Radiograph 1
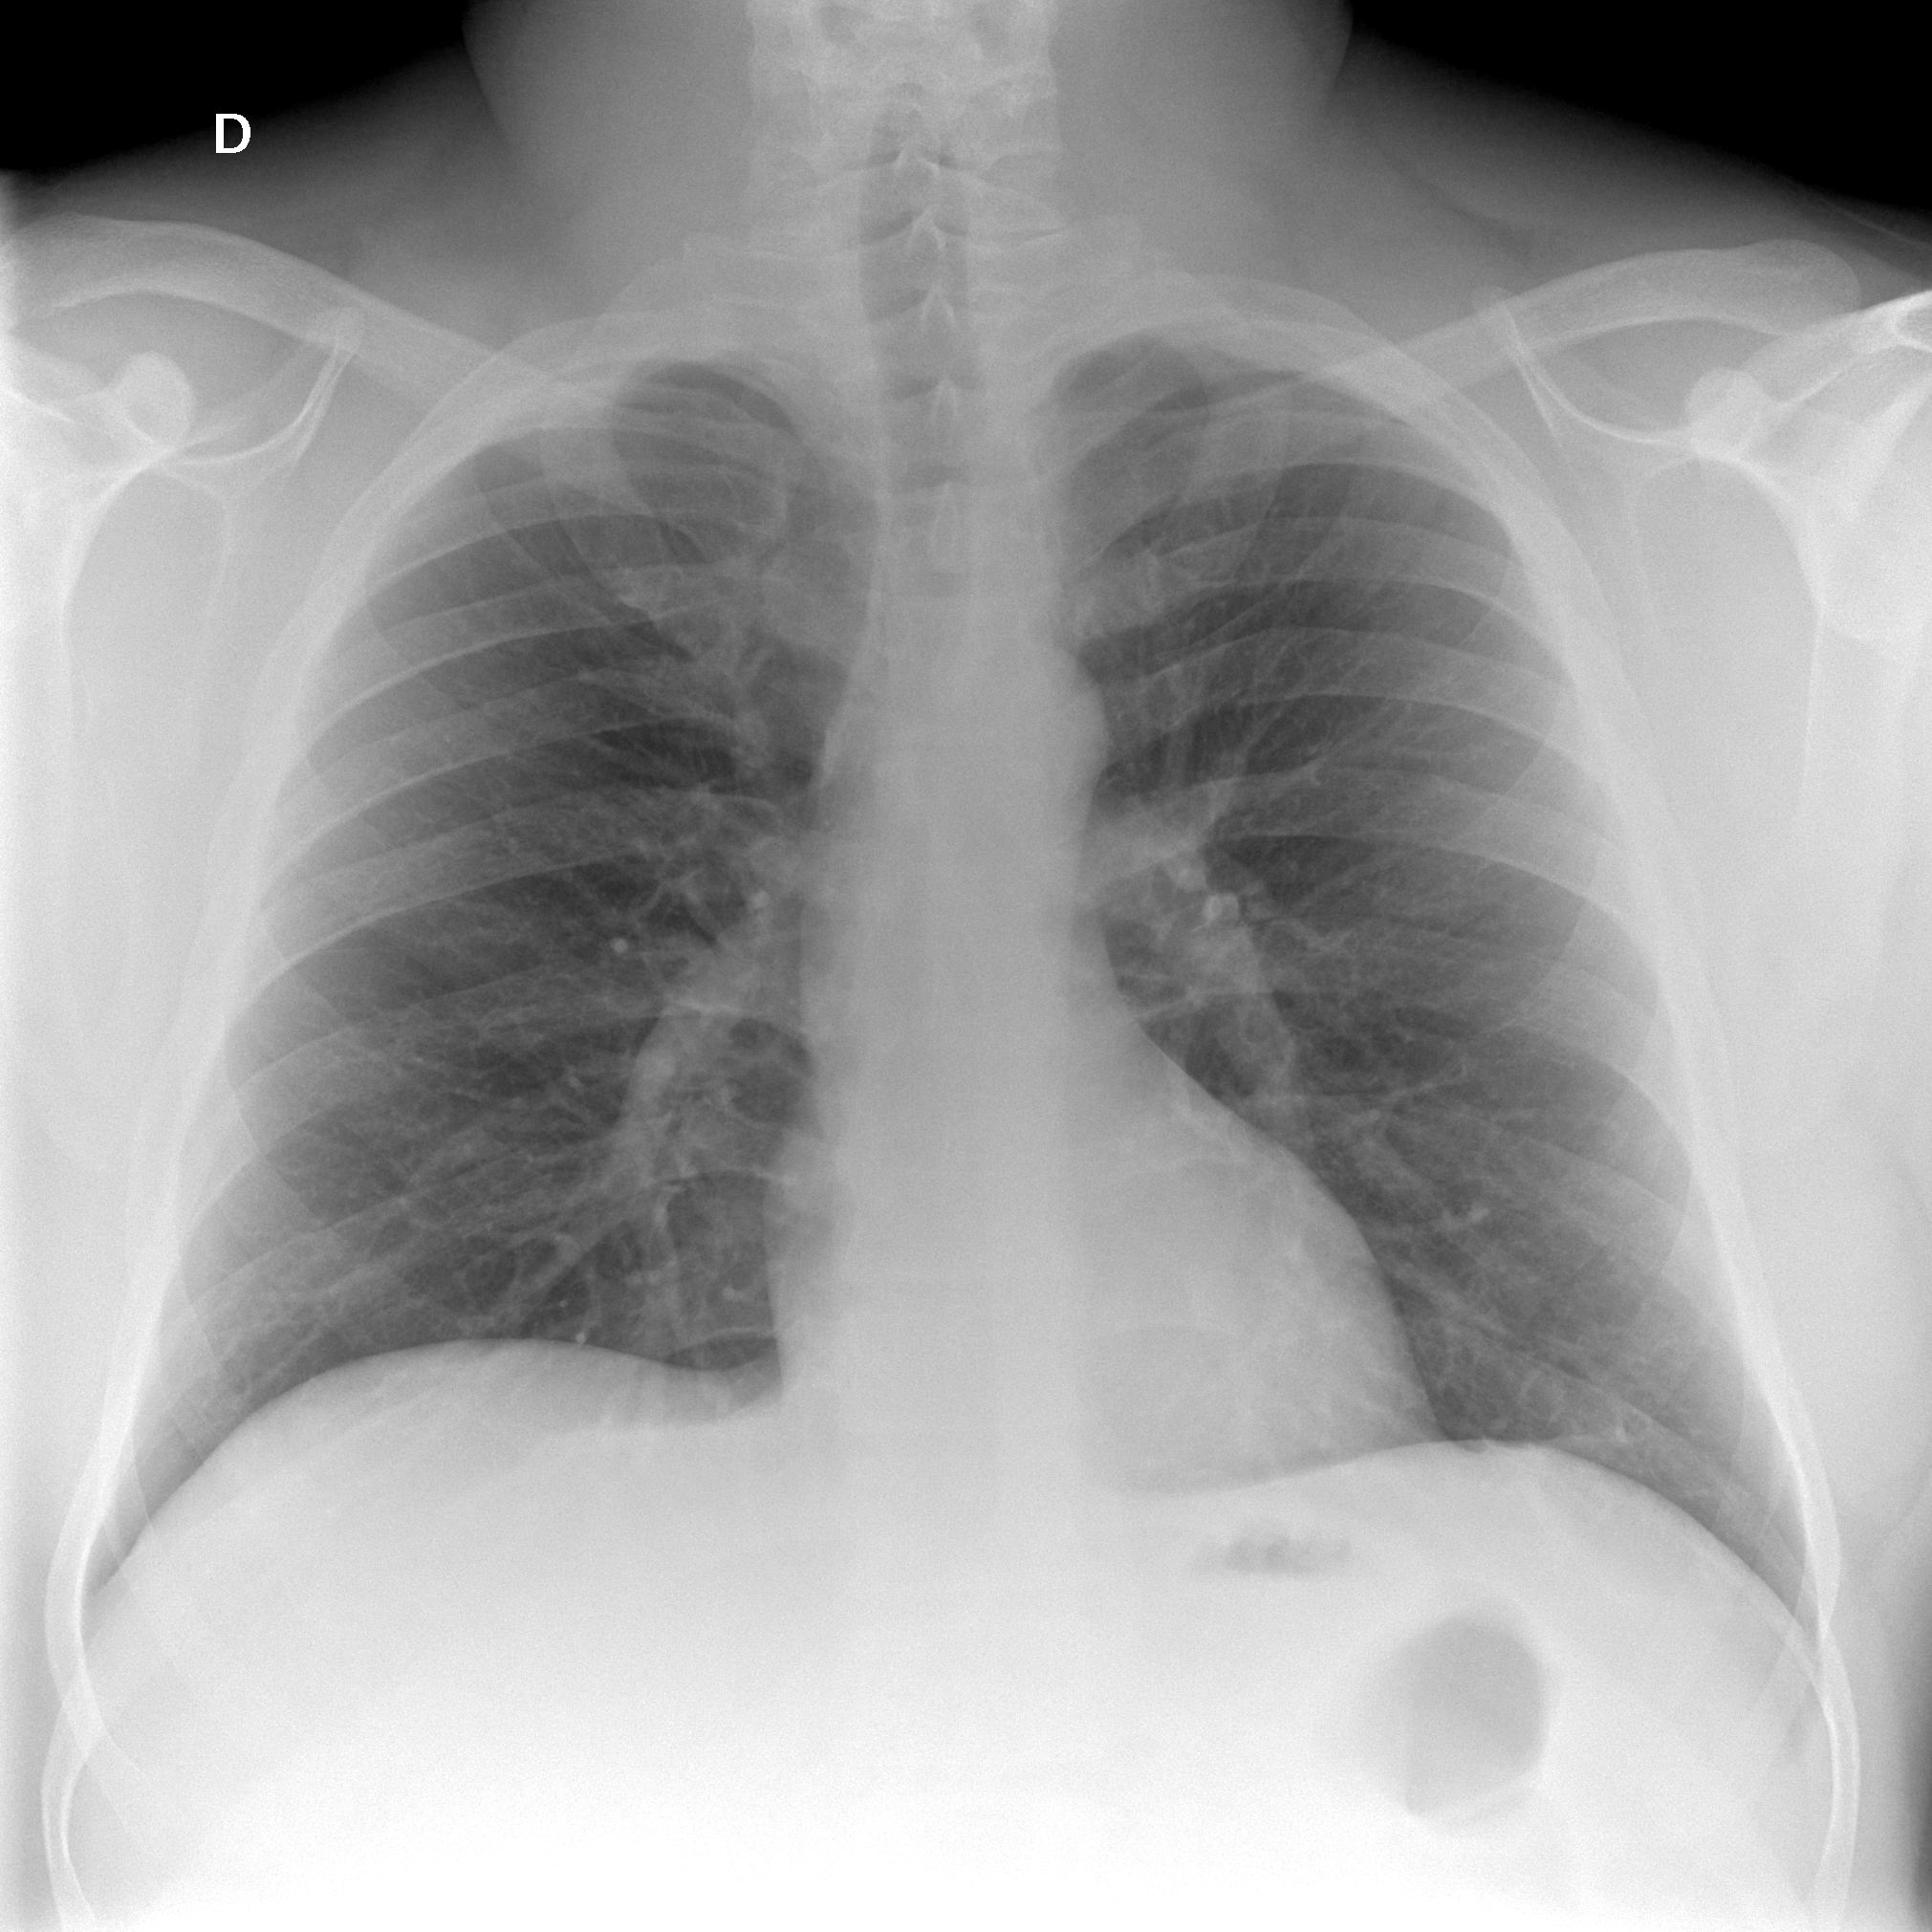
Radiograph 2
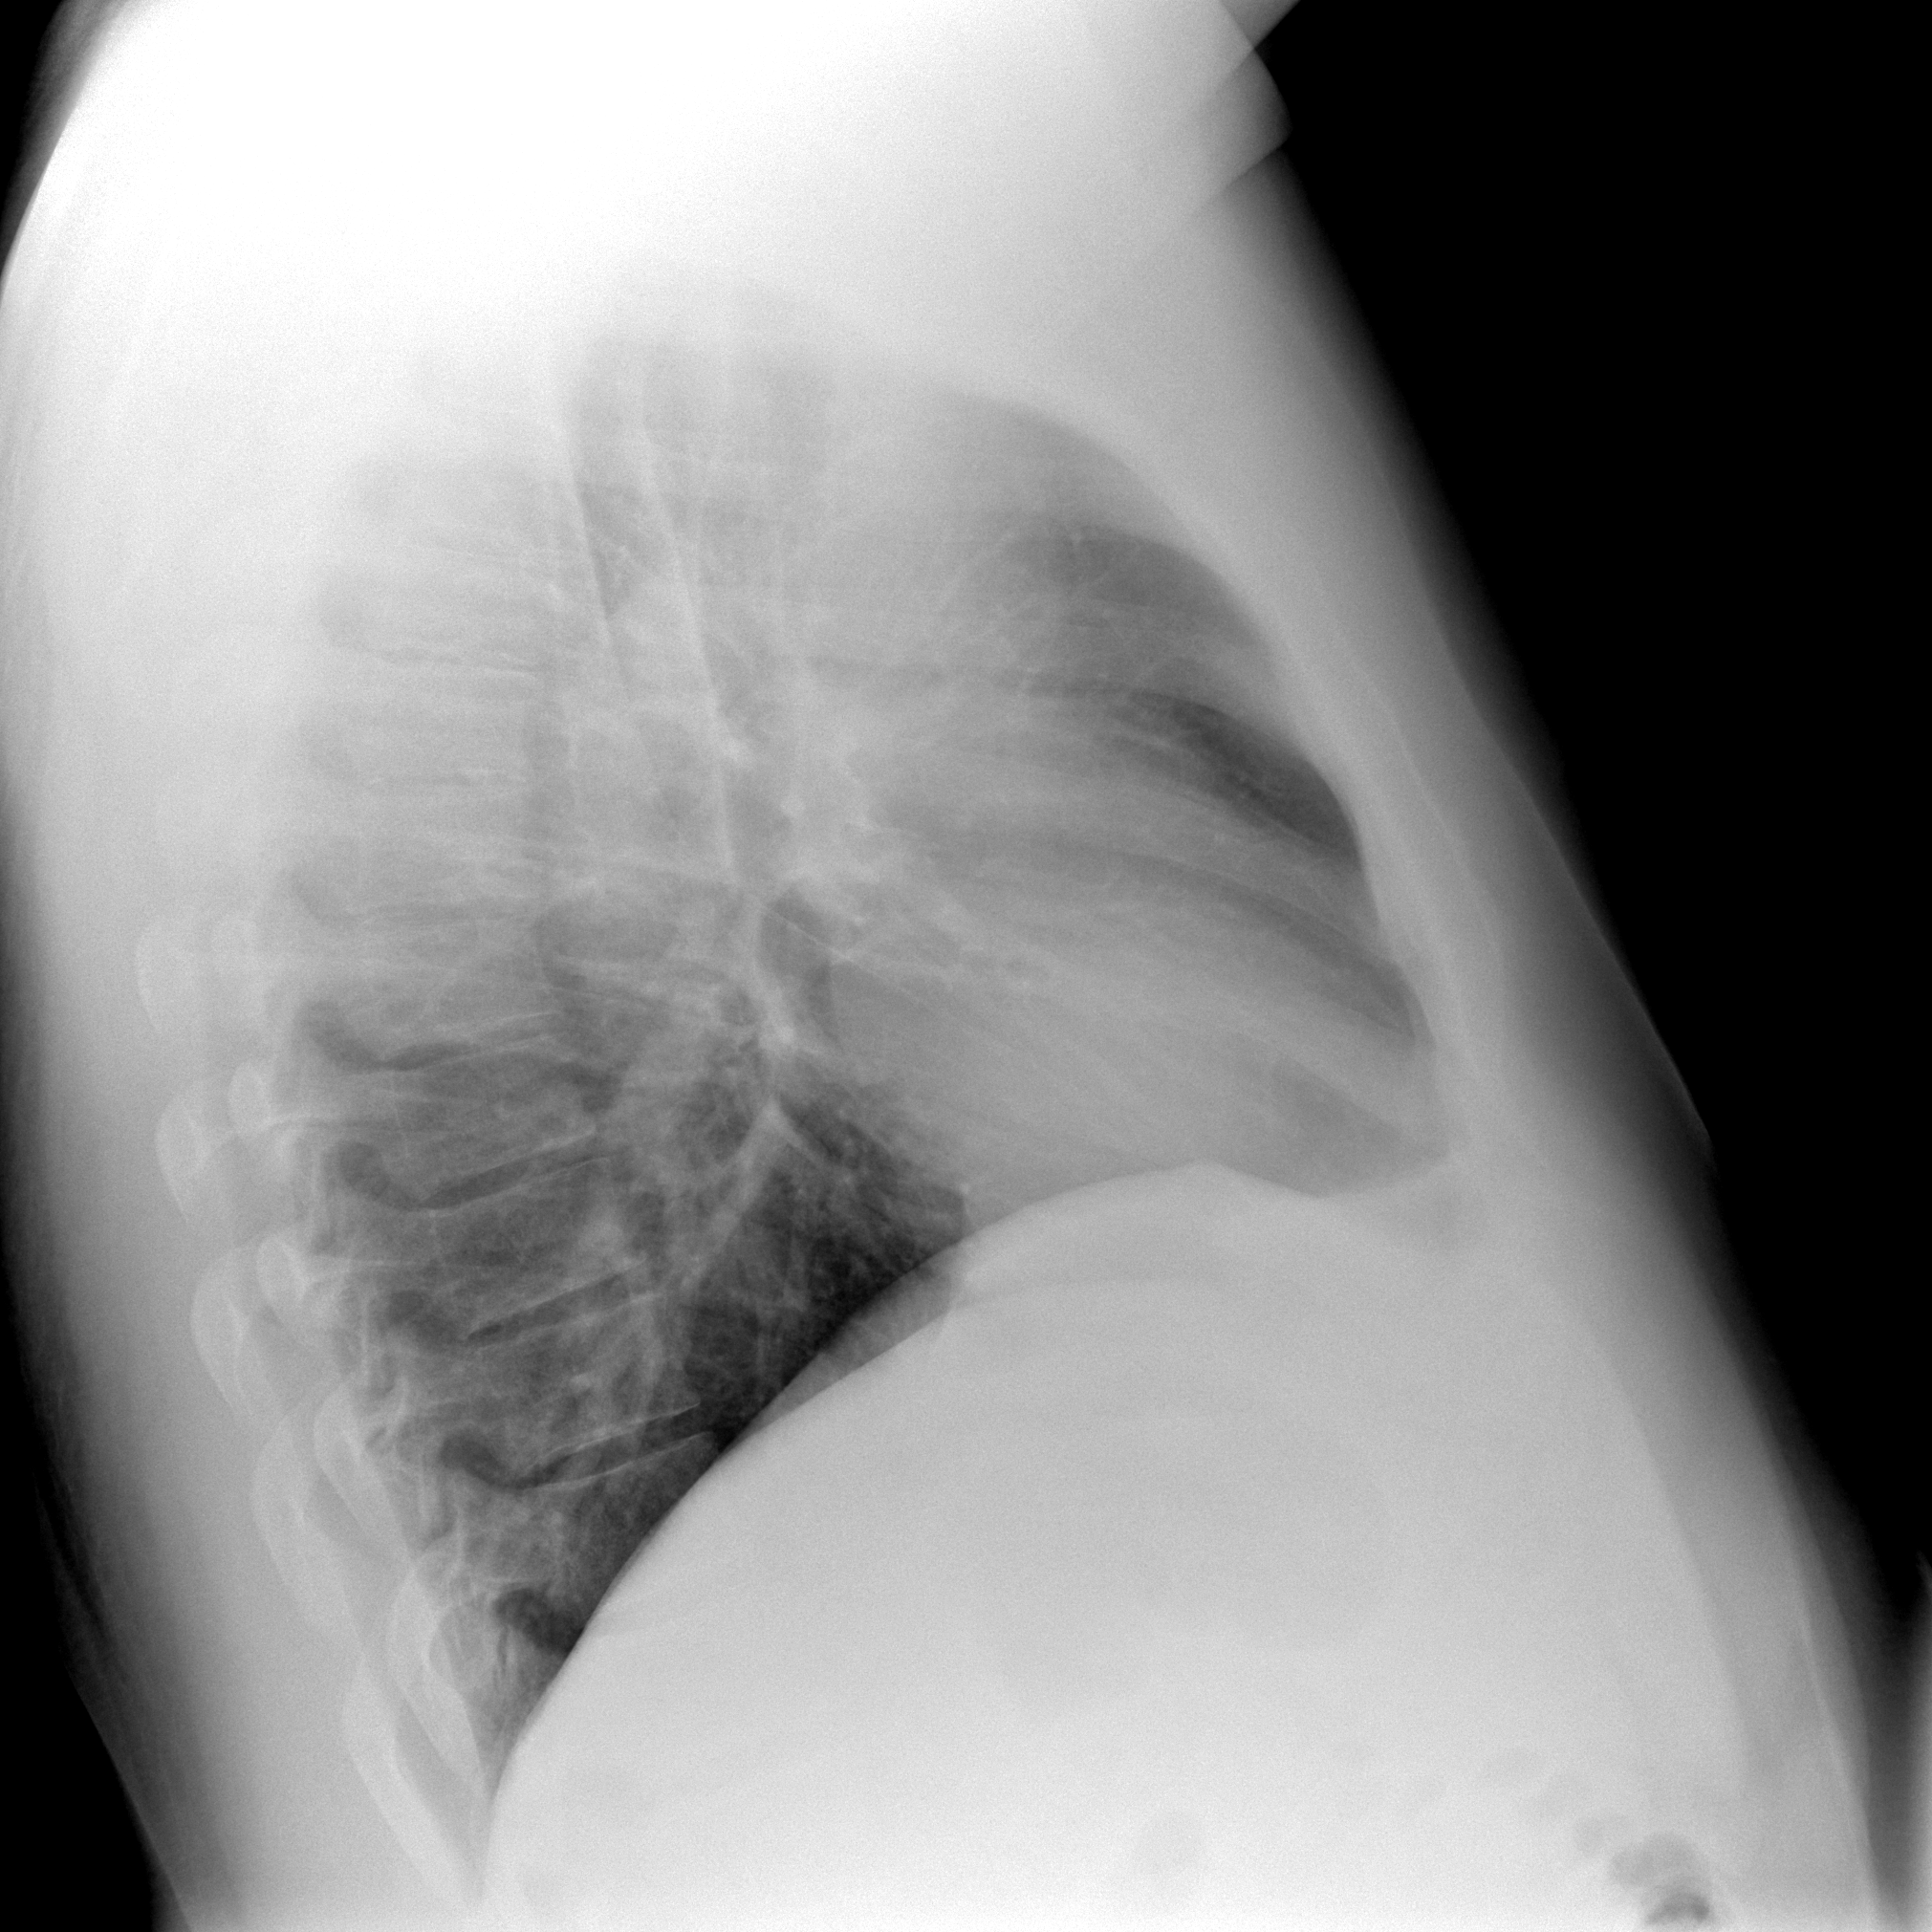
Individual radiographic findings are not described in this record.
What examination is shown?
Chest radiographs from one examination: PA (Radiograph 1), lateral (Radiograph 2).
A nasopharyngeal swab did not detect SARS-CoV-2 in this patient.
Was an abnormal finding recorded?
No. The examination was classed as showing no apparent lung pathology.